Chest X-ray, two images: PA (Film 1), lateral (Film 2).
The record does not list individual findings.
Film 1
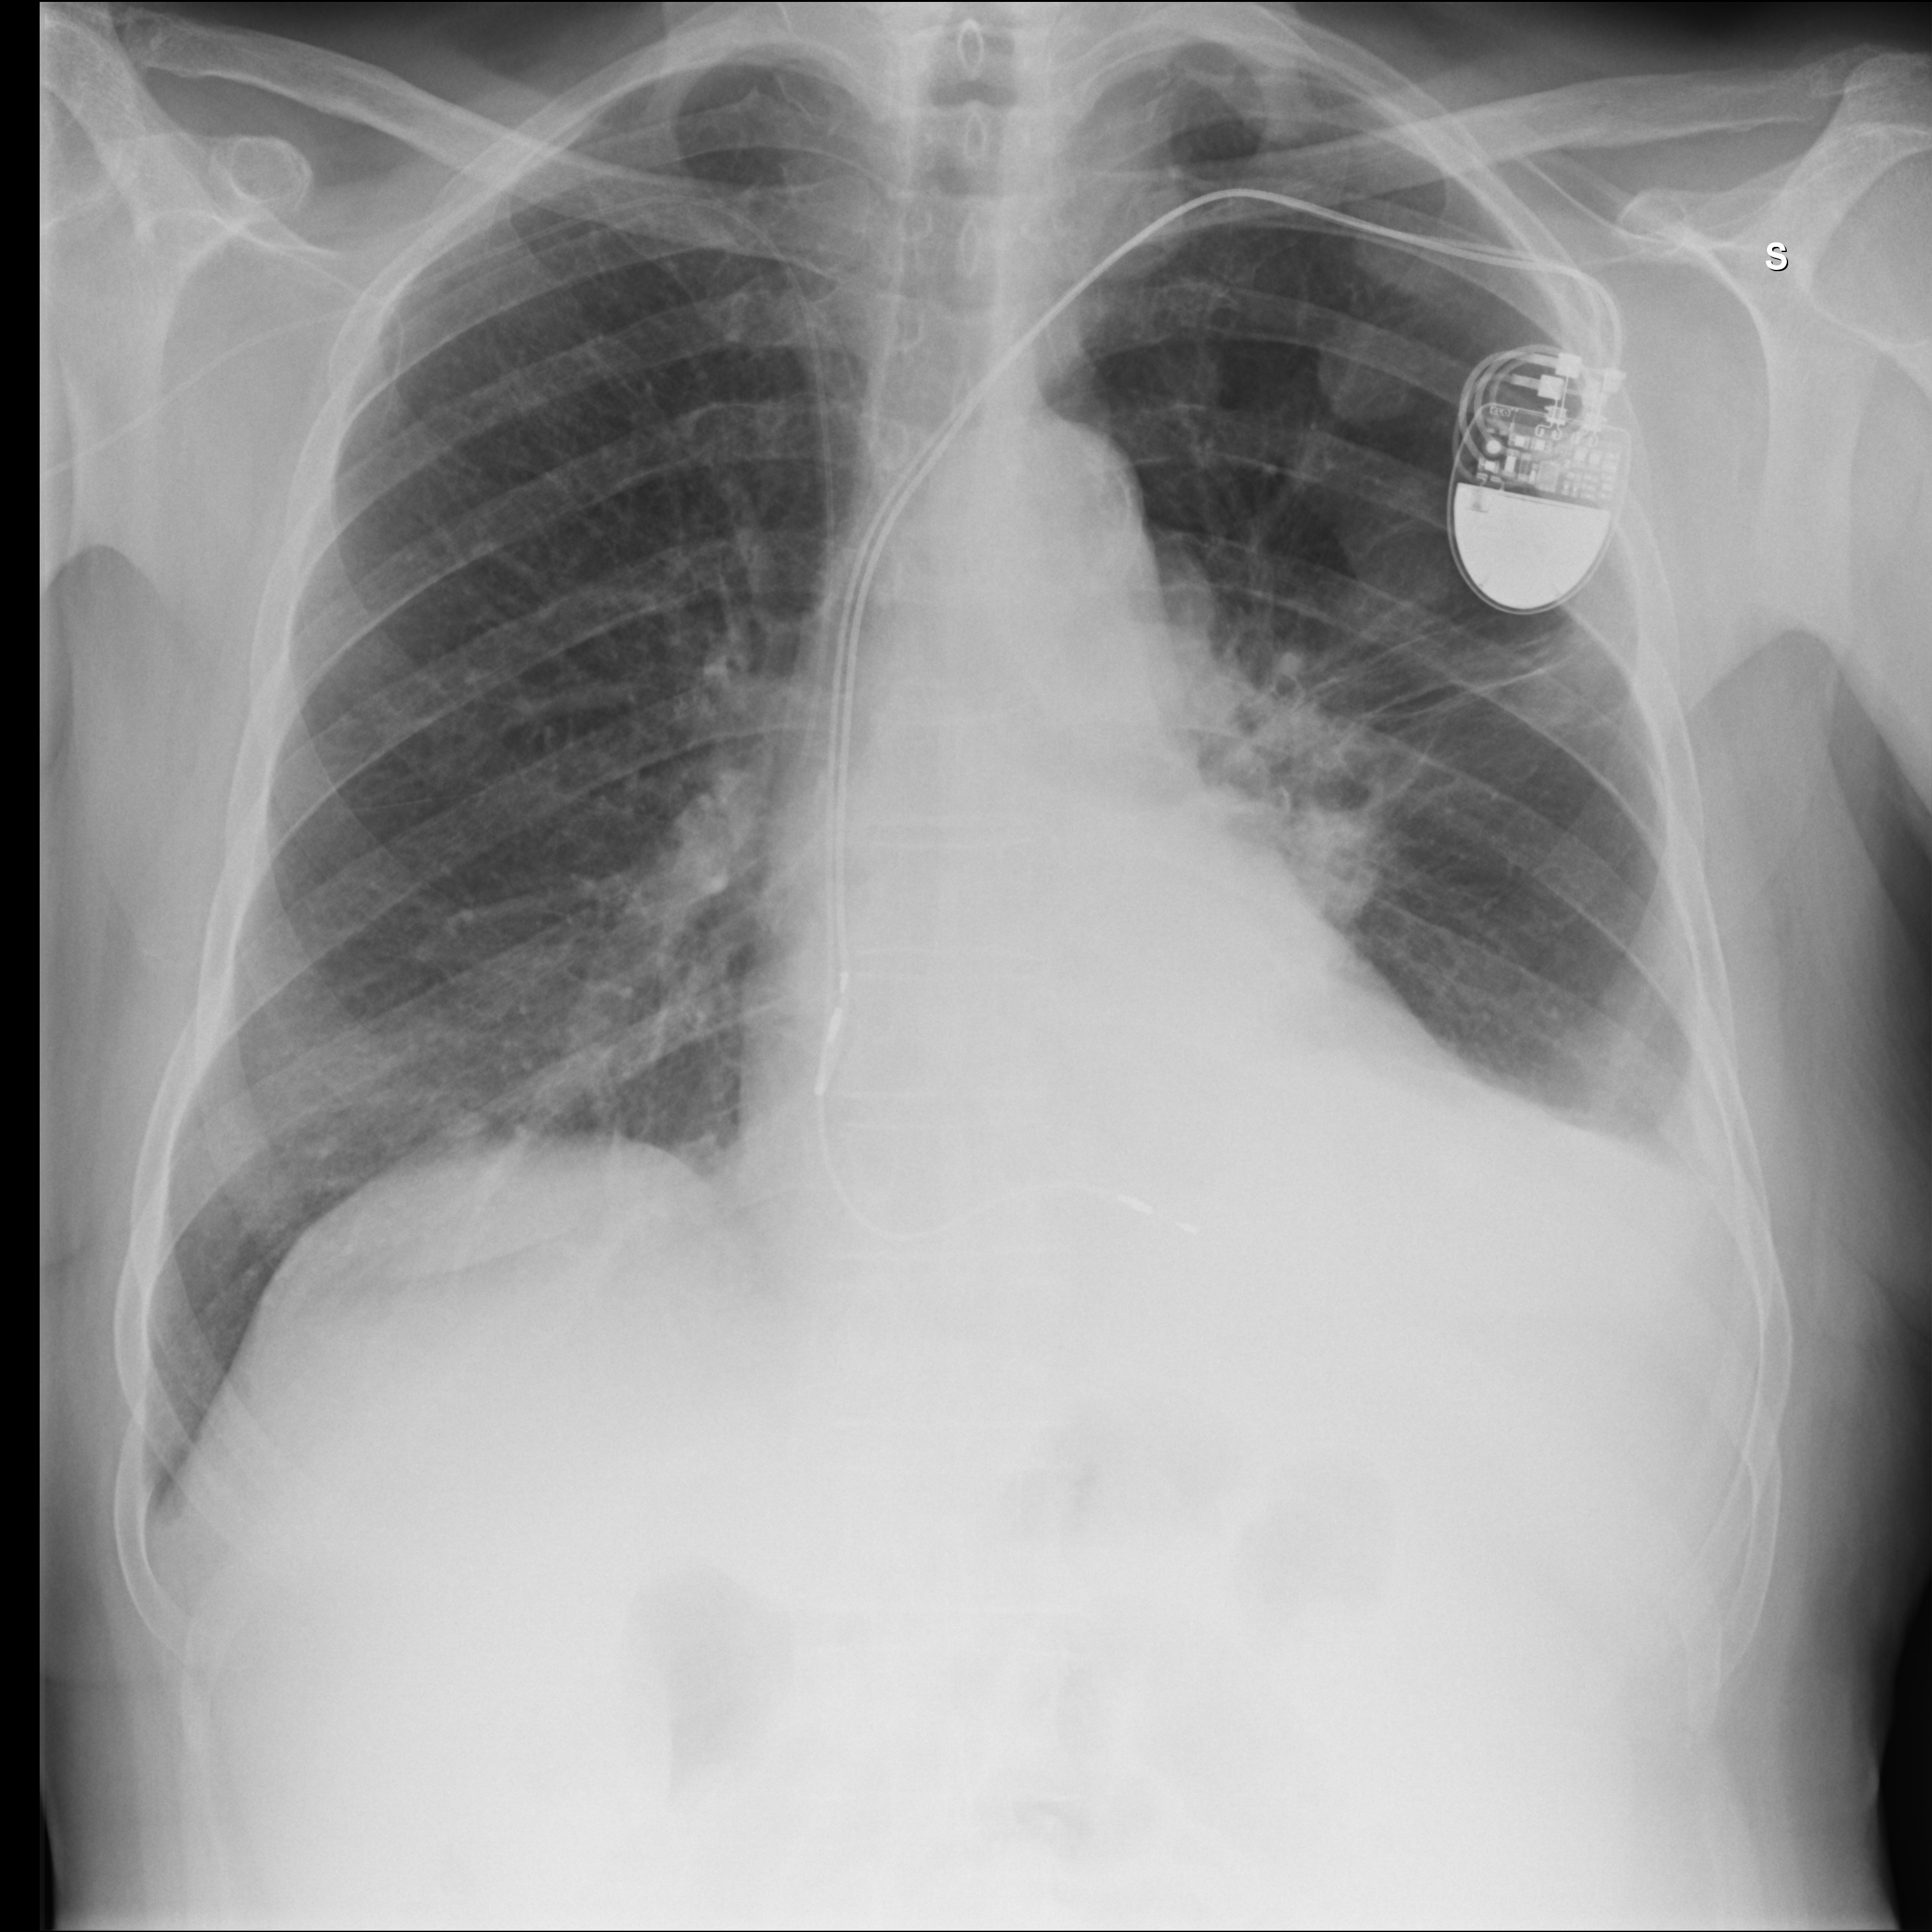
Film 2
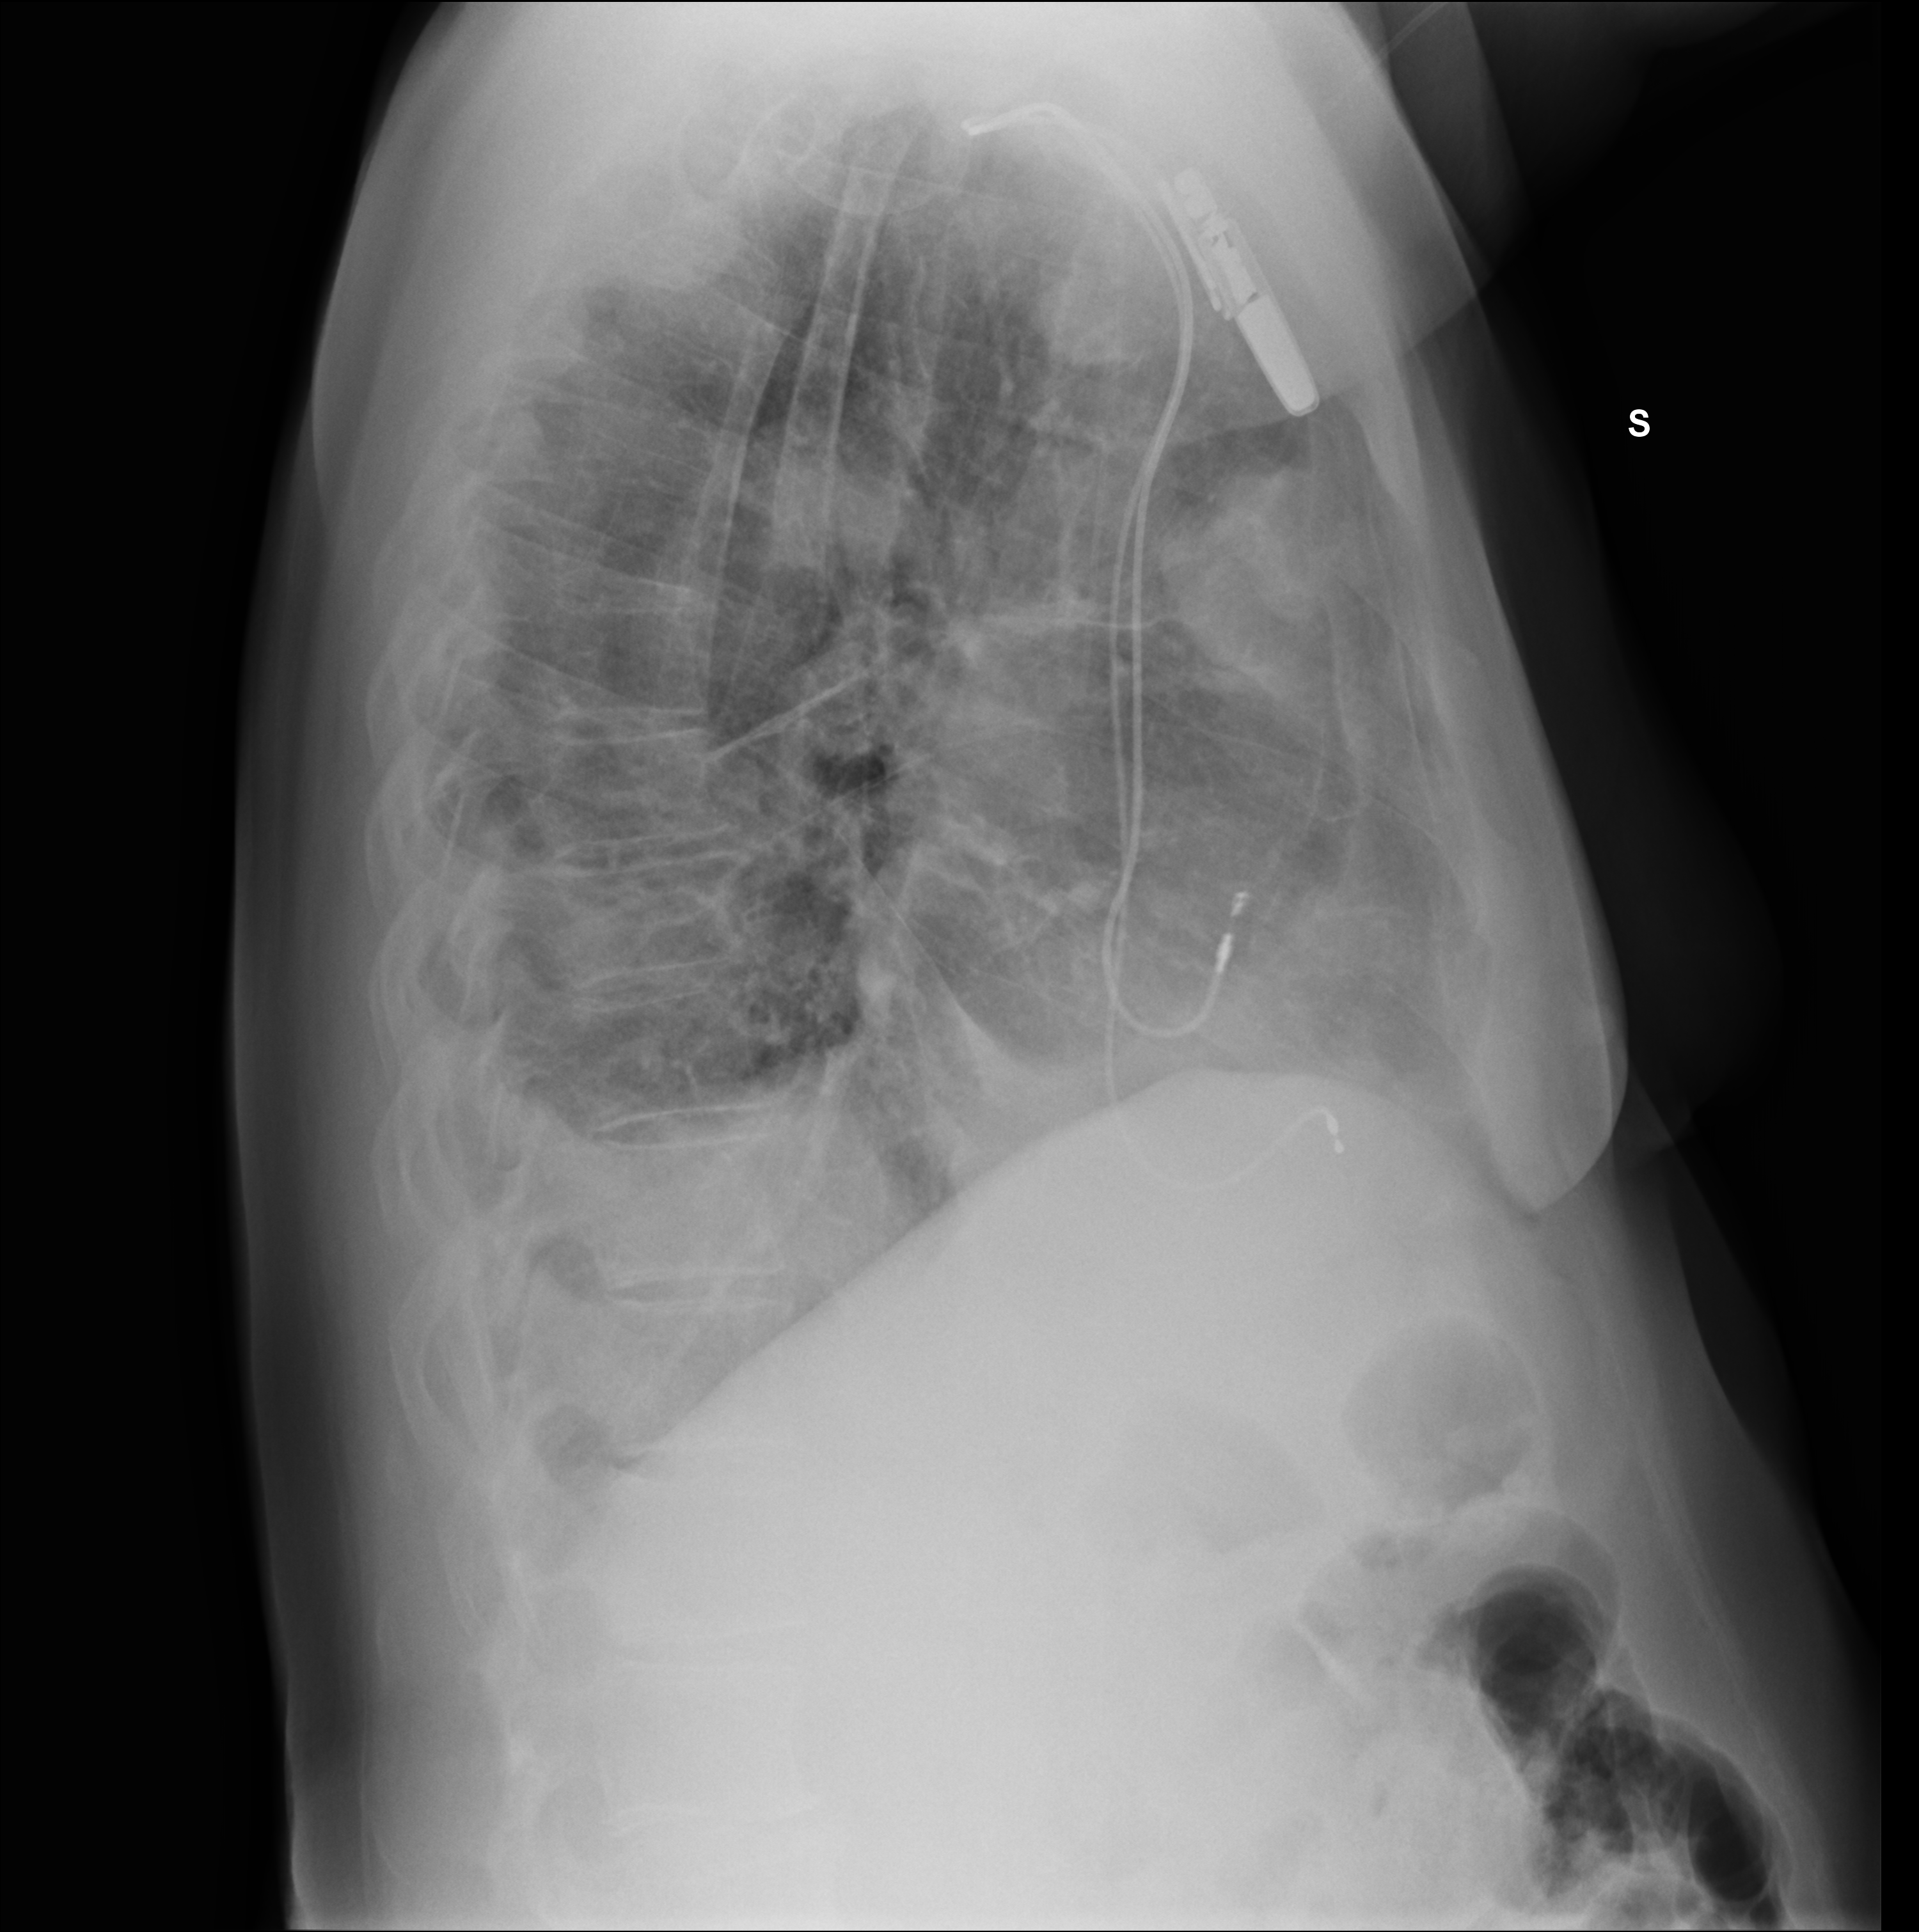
LABORATORY (SARS-CoV-2, nasopharyngeal swab):
Negative.
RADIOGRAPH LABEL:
Abnormal (finding recorded).